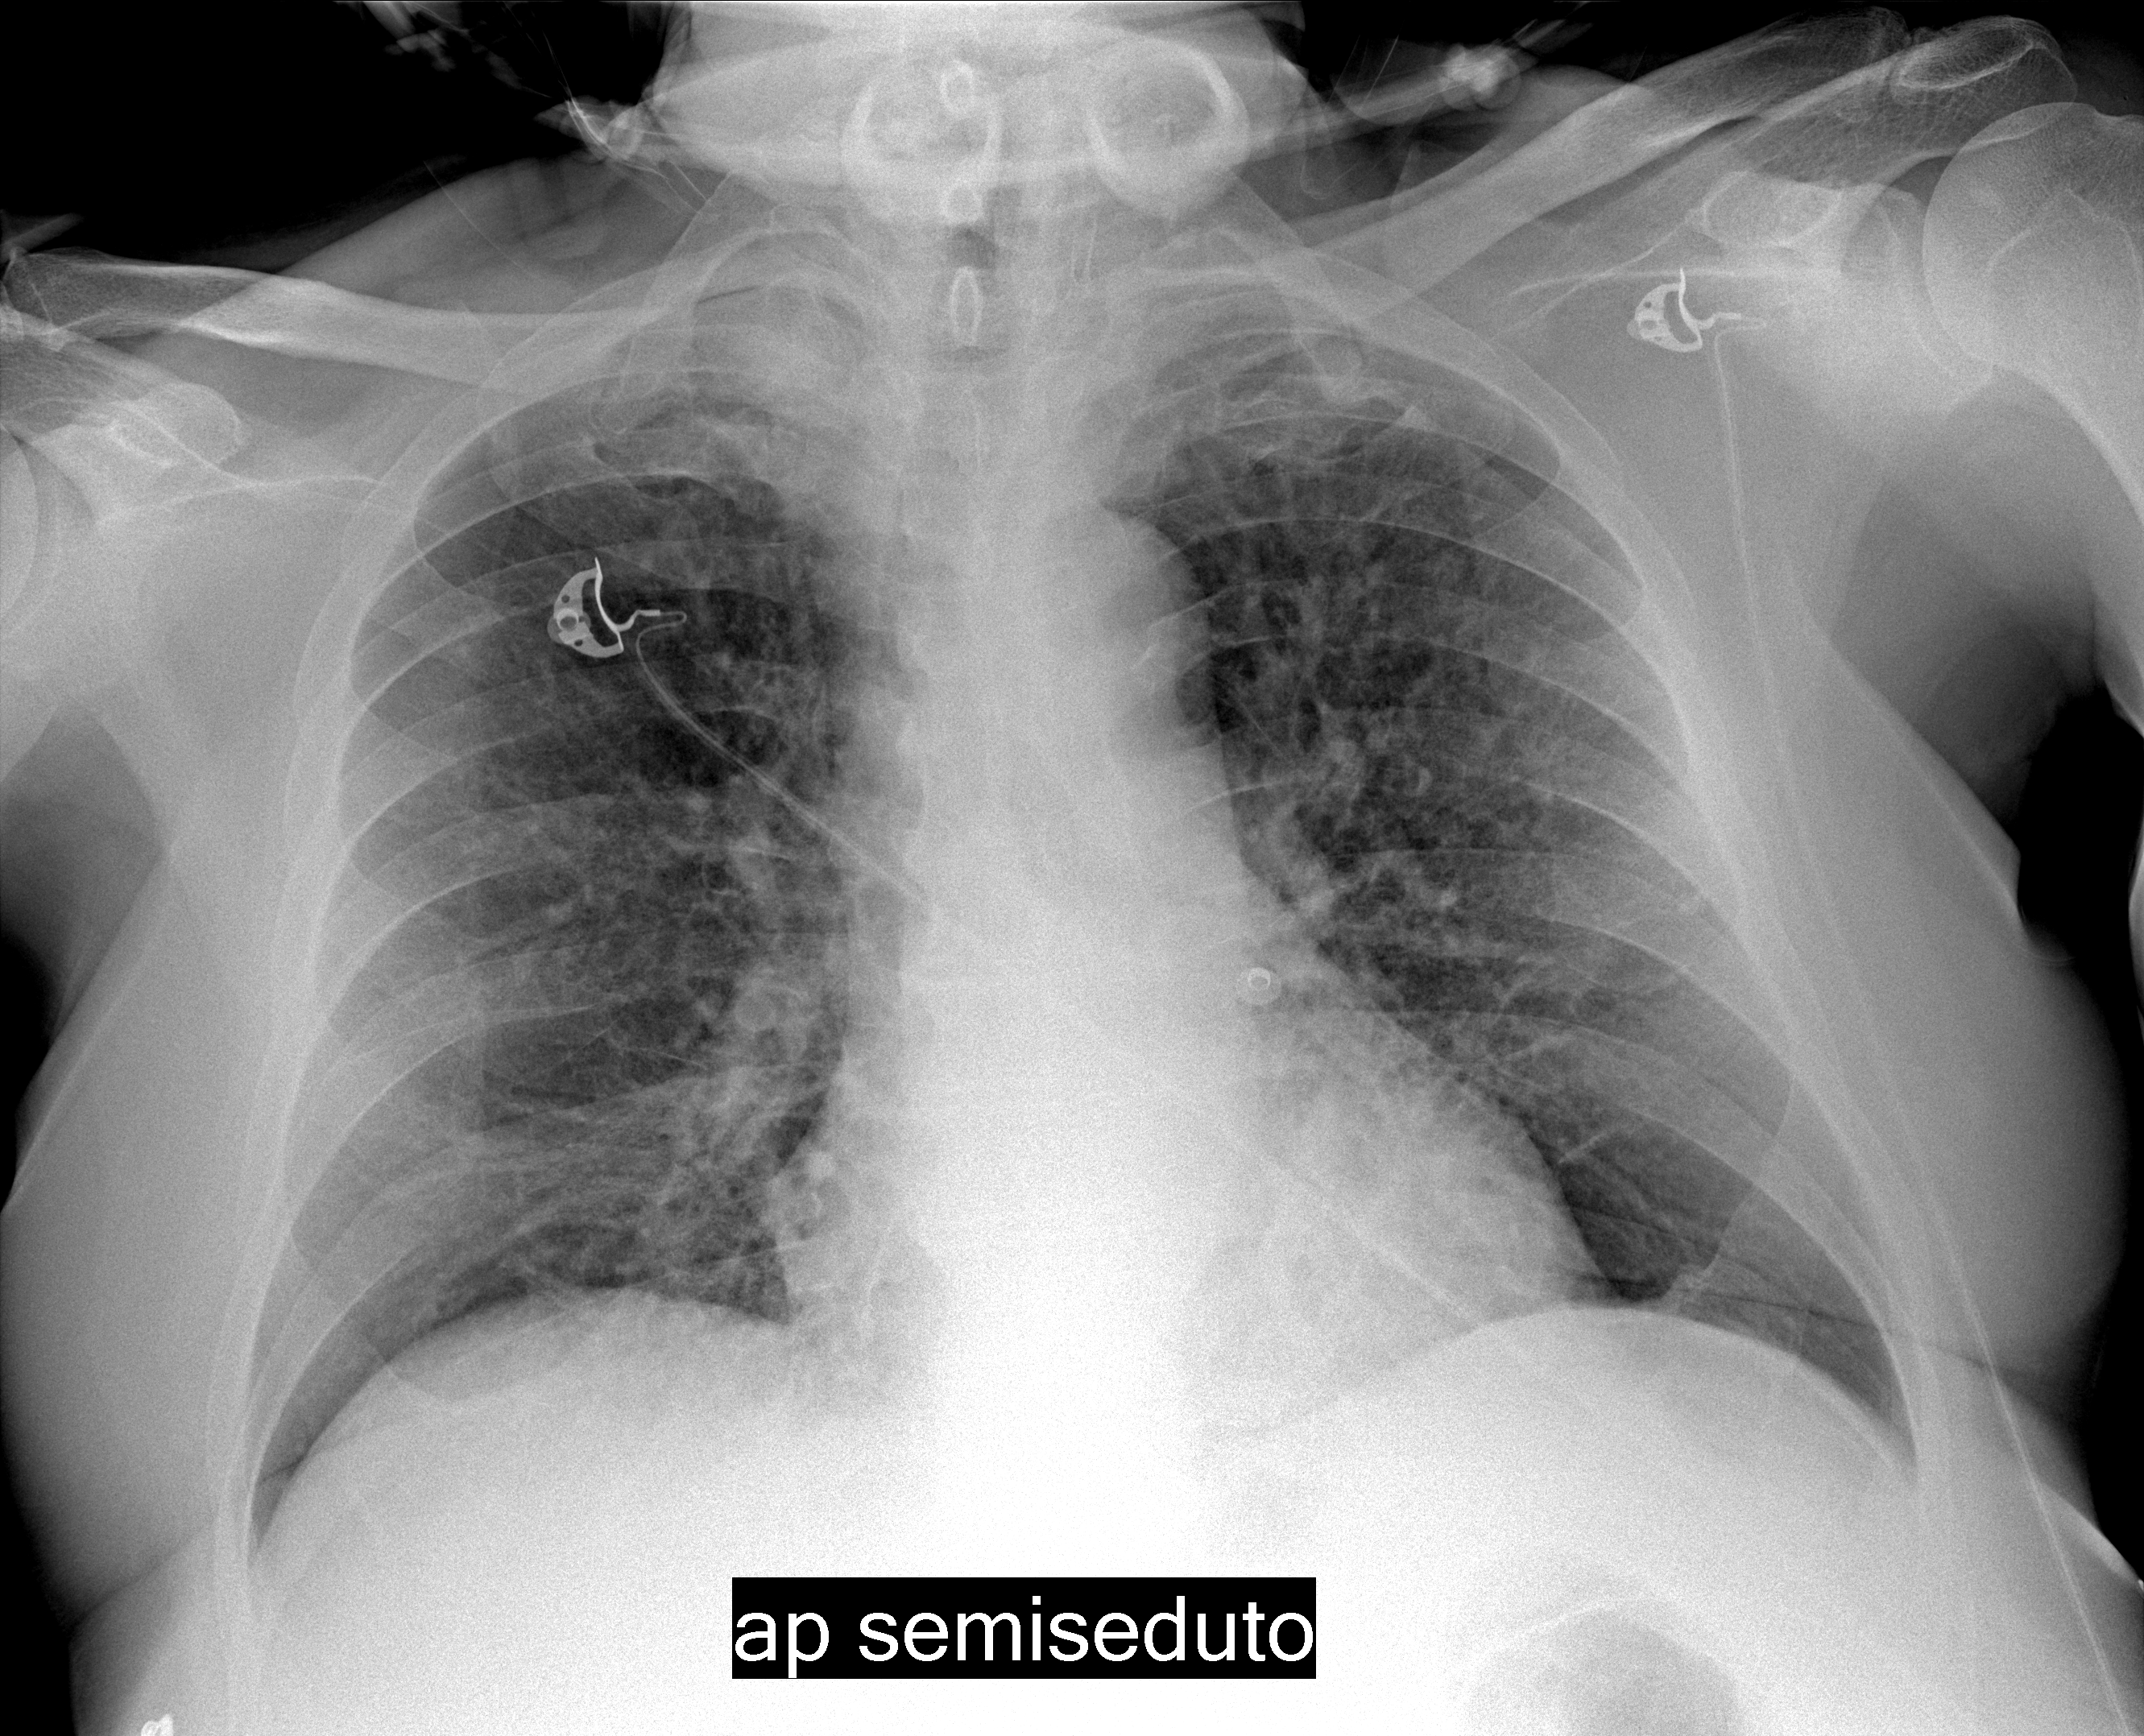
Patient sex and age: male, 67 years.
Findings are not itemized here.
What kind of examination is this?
Plain film of the chest, AP (anteroposterior) view.
The nasopharyngeal swab was positive for SARS-CoV-2.
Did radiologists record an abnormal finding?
No. Review by radiologists found no apparent lung pathology.